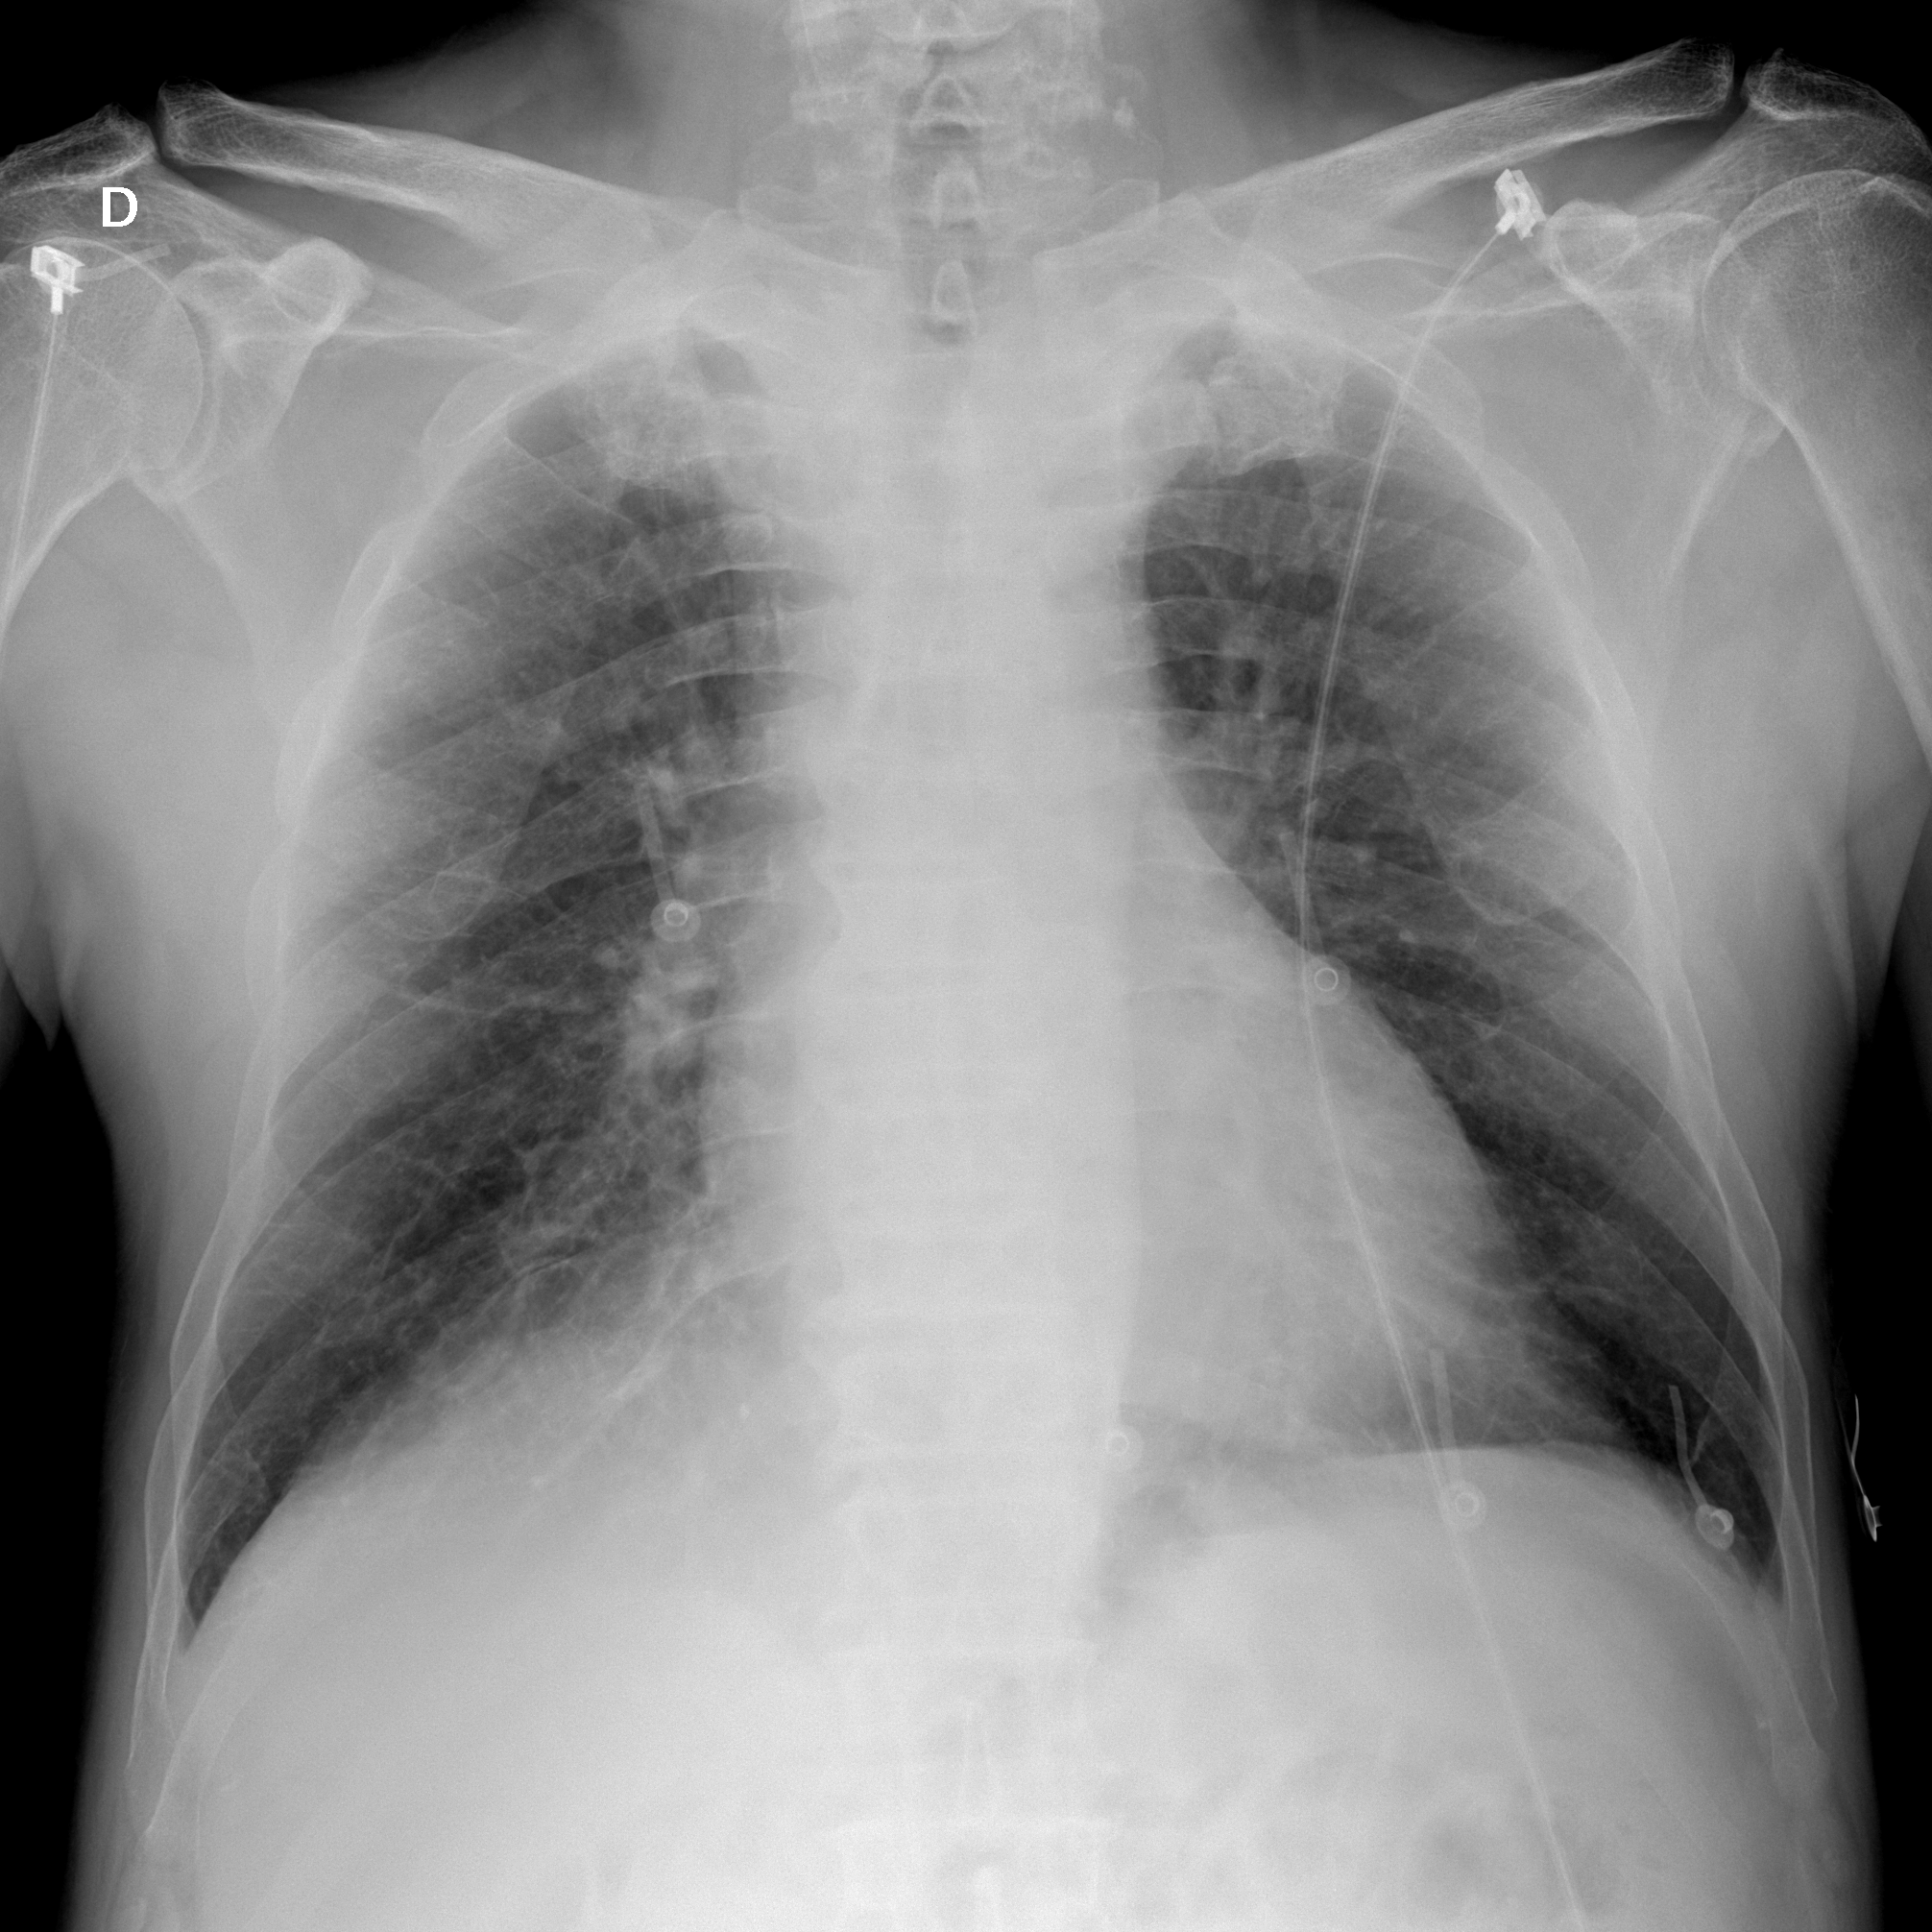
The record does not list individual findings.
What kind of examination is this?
Chest radiograph, AP view.
A nasopharyngeal swab did not detect SARS-CoV-2 in this patient.
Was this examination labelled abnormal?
No. No apparent lung abnormality was recorded.